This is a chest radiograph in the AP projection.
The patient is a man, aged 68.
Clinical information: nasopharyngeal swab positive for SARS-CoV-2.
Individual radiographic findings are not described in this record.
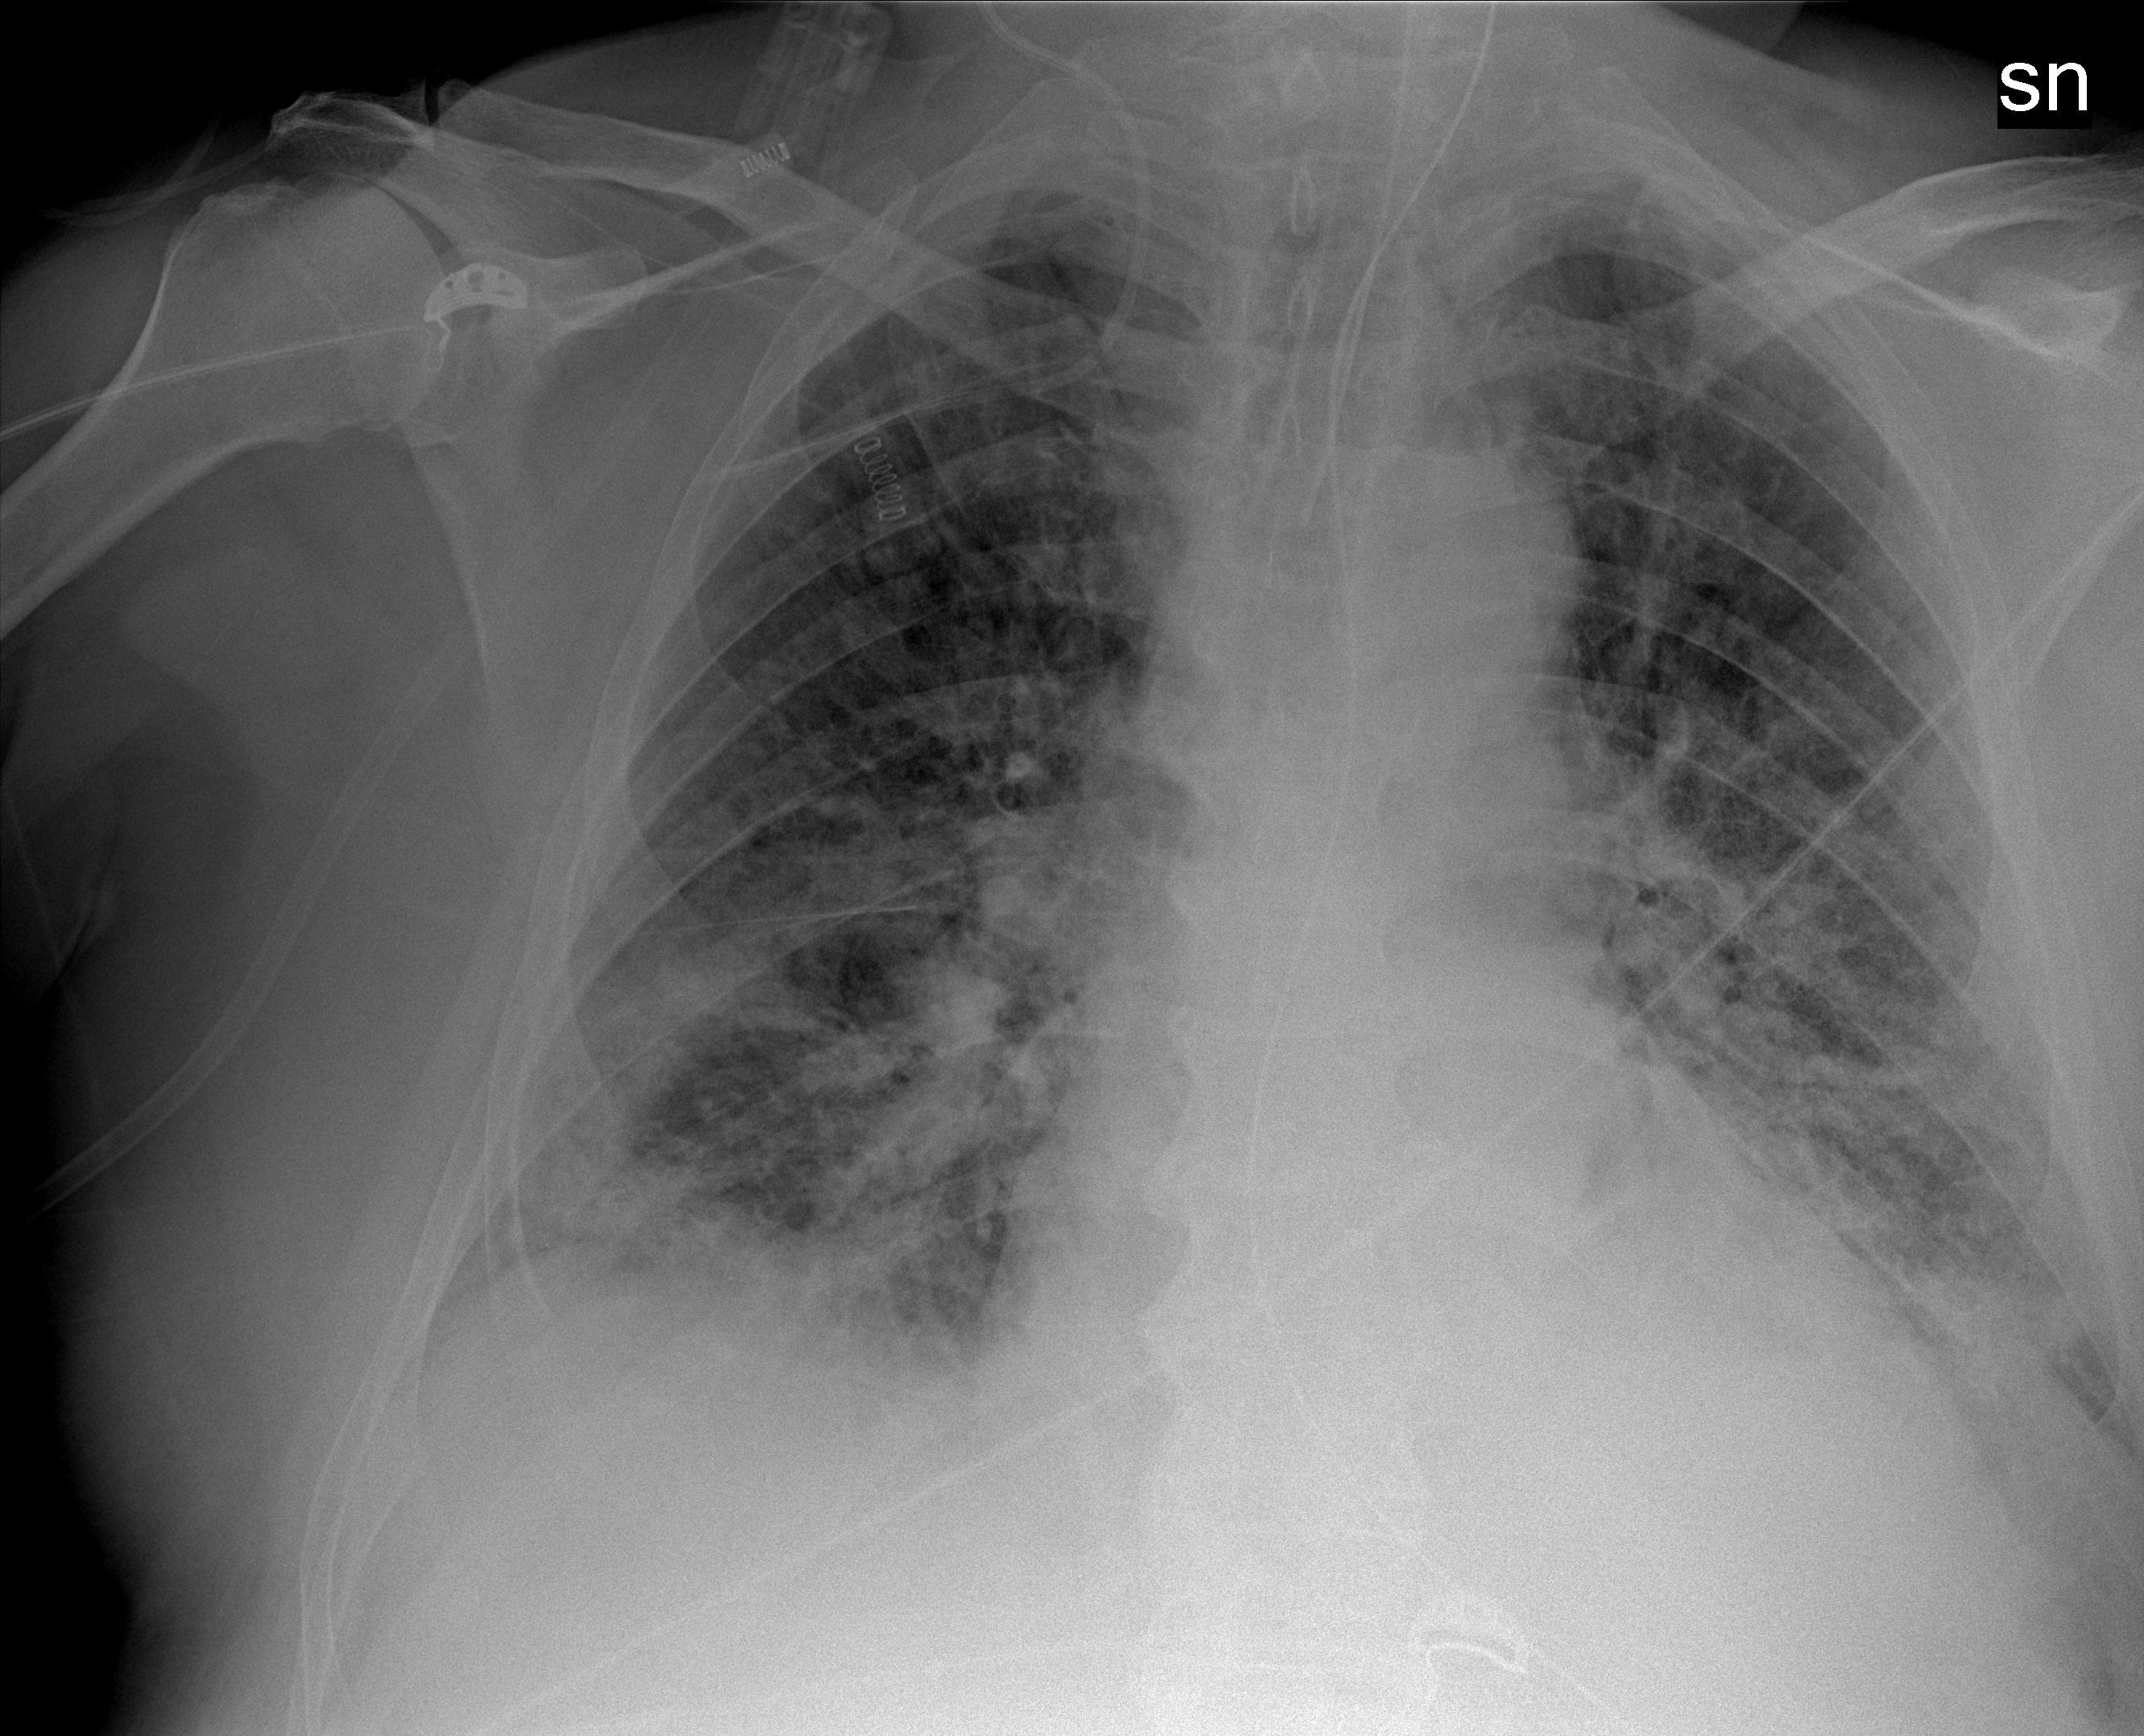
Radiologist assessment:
Radiological finding recorded.